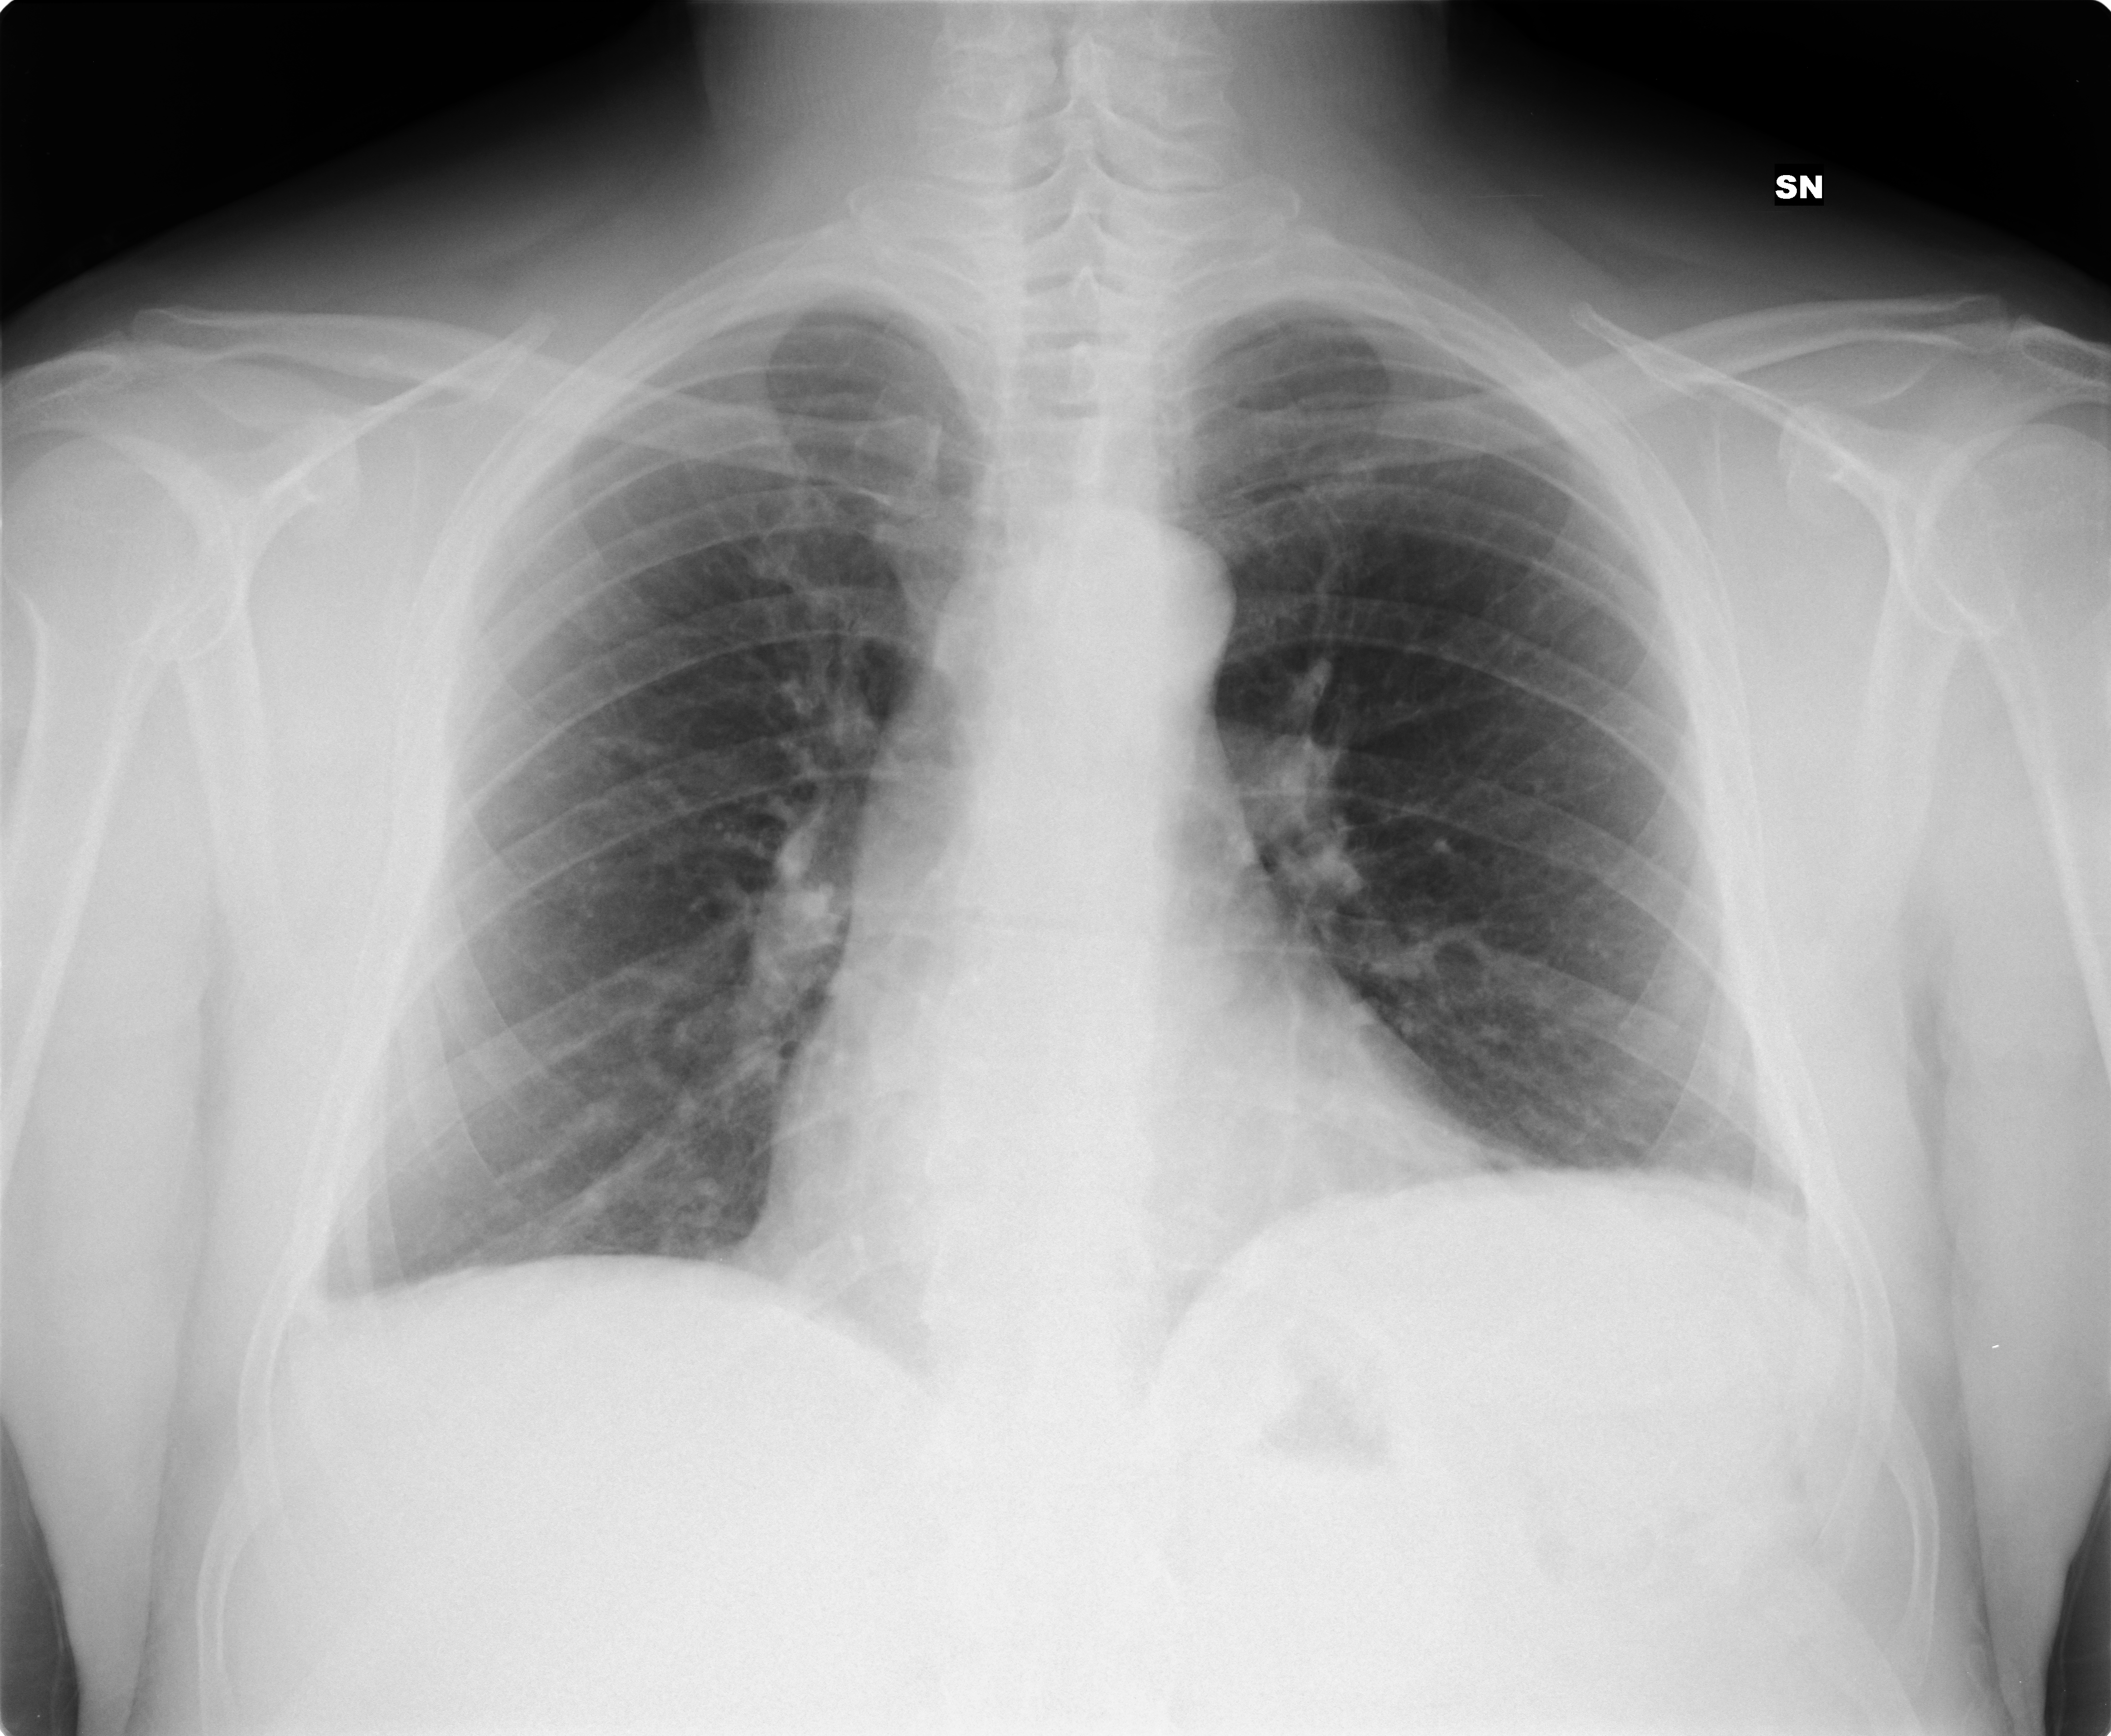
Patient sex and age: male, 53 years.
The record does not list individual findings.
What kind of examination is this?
Plain film of the chest.
Laboratory testing of a nasopharyngeal swab was positive for SARS-CoV-2.
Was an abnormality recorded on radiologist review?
No. Review by radiologists found no apparent lung pathology.